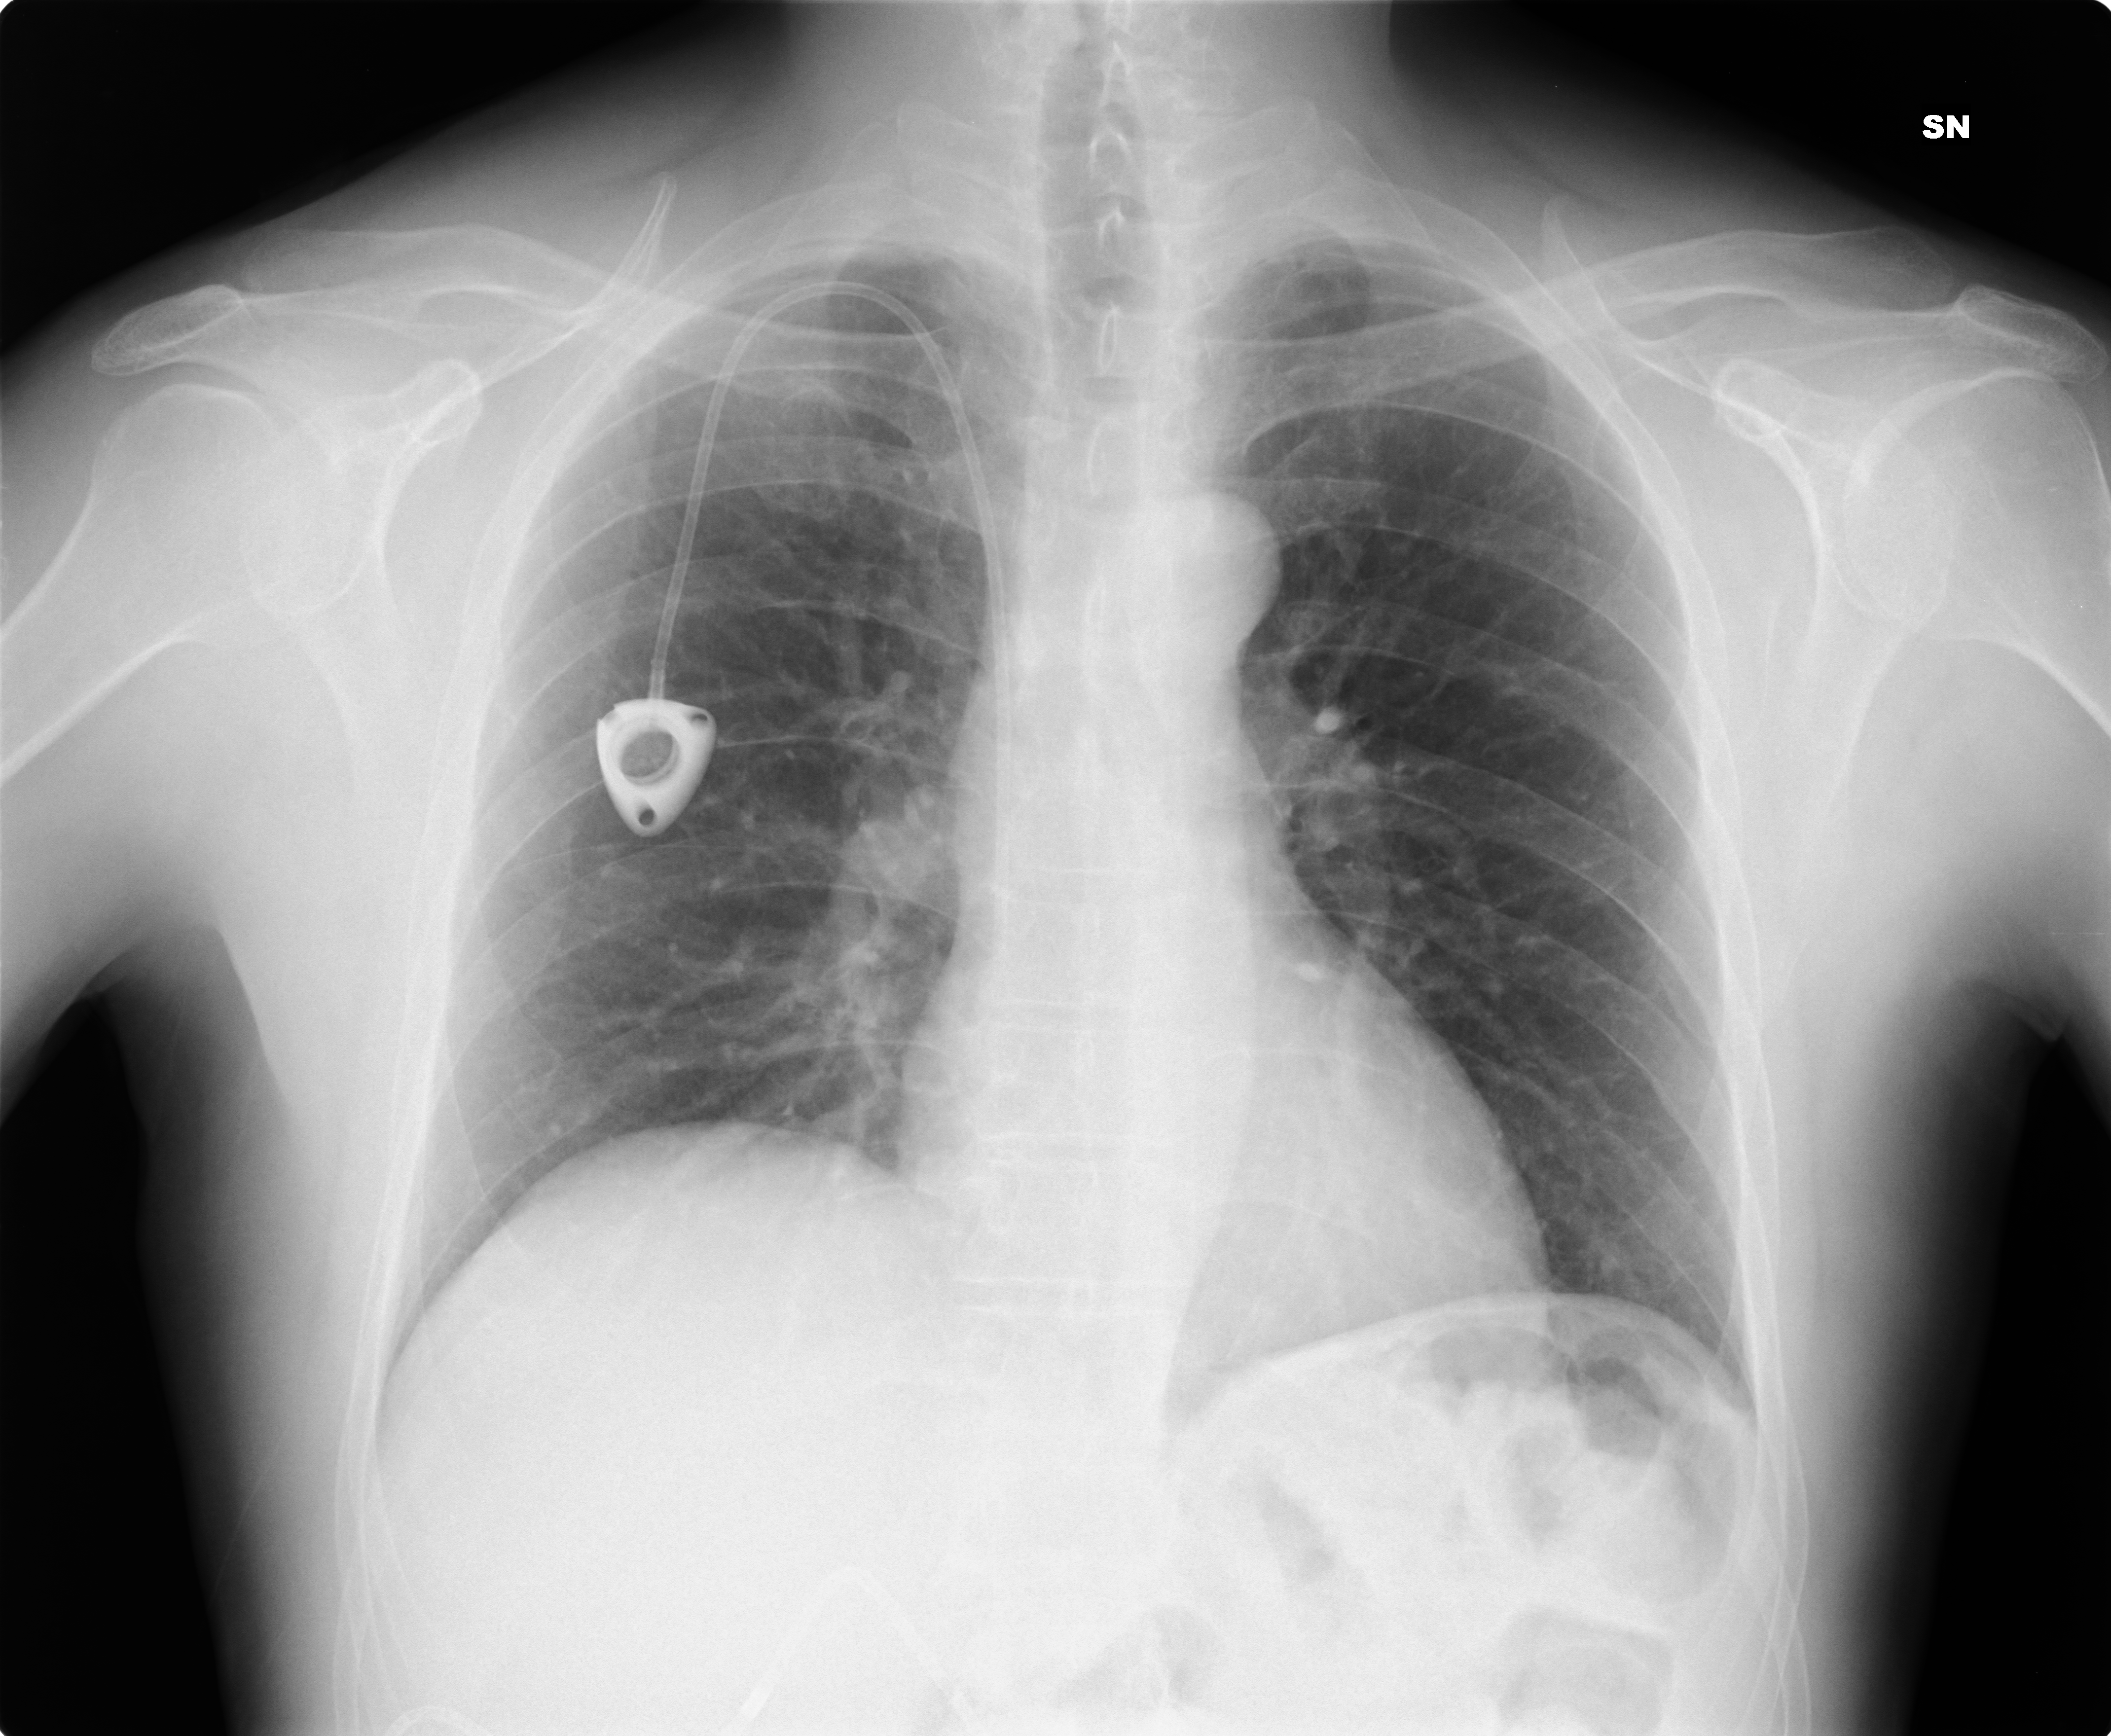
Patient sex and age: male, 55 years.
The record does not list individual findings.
Chest X-ray (CXR).
SARS-CoV-2 swab:
Negative.
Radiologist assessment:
No apparent lung finding recorded.